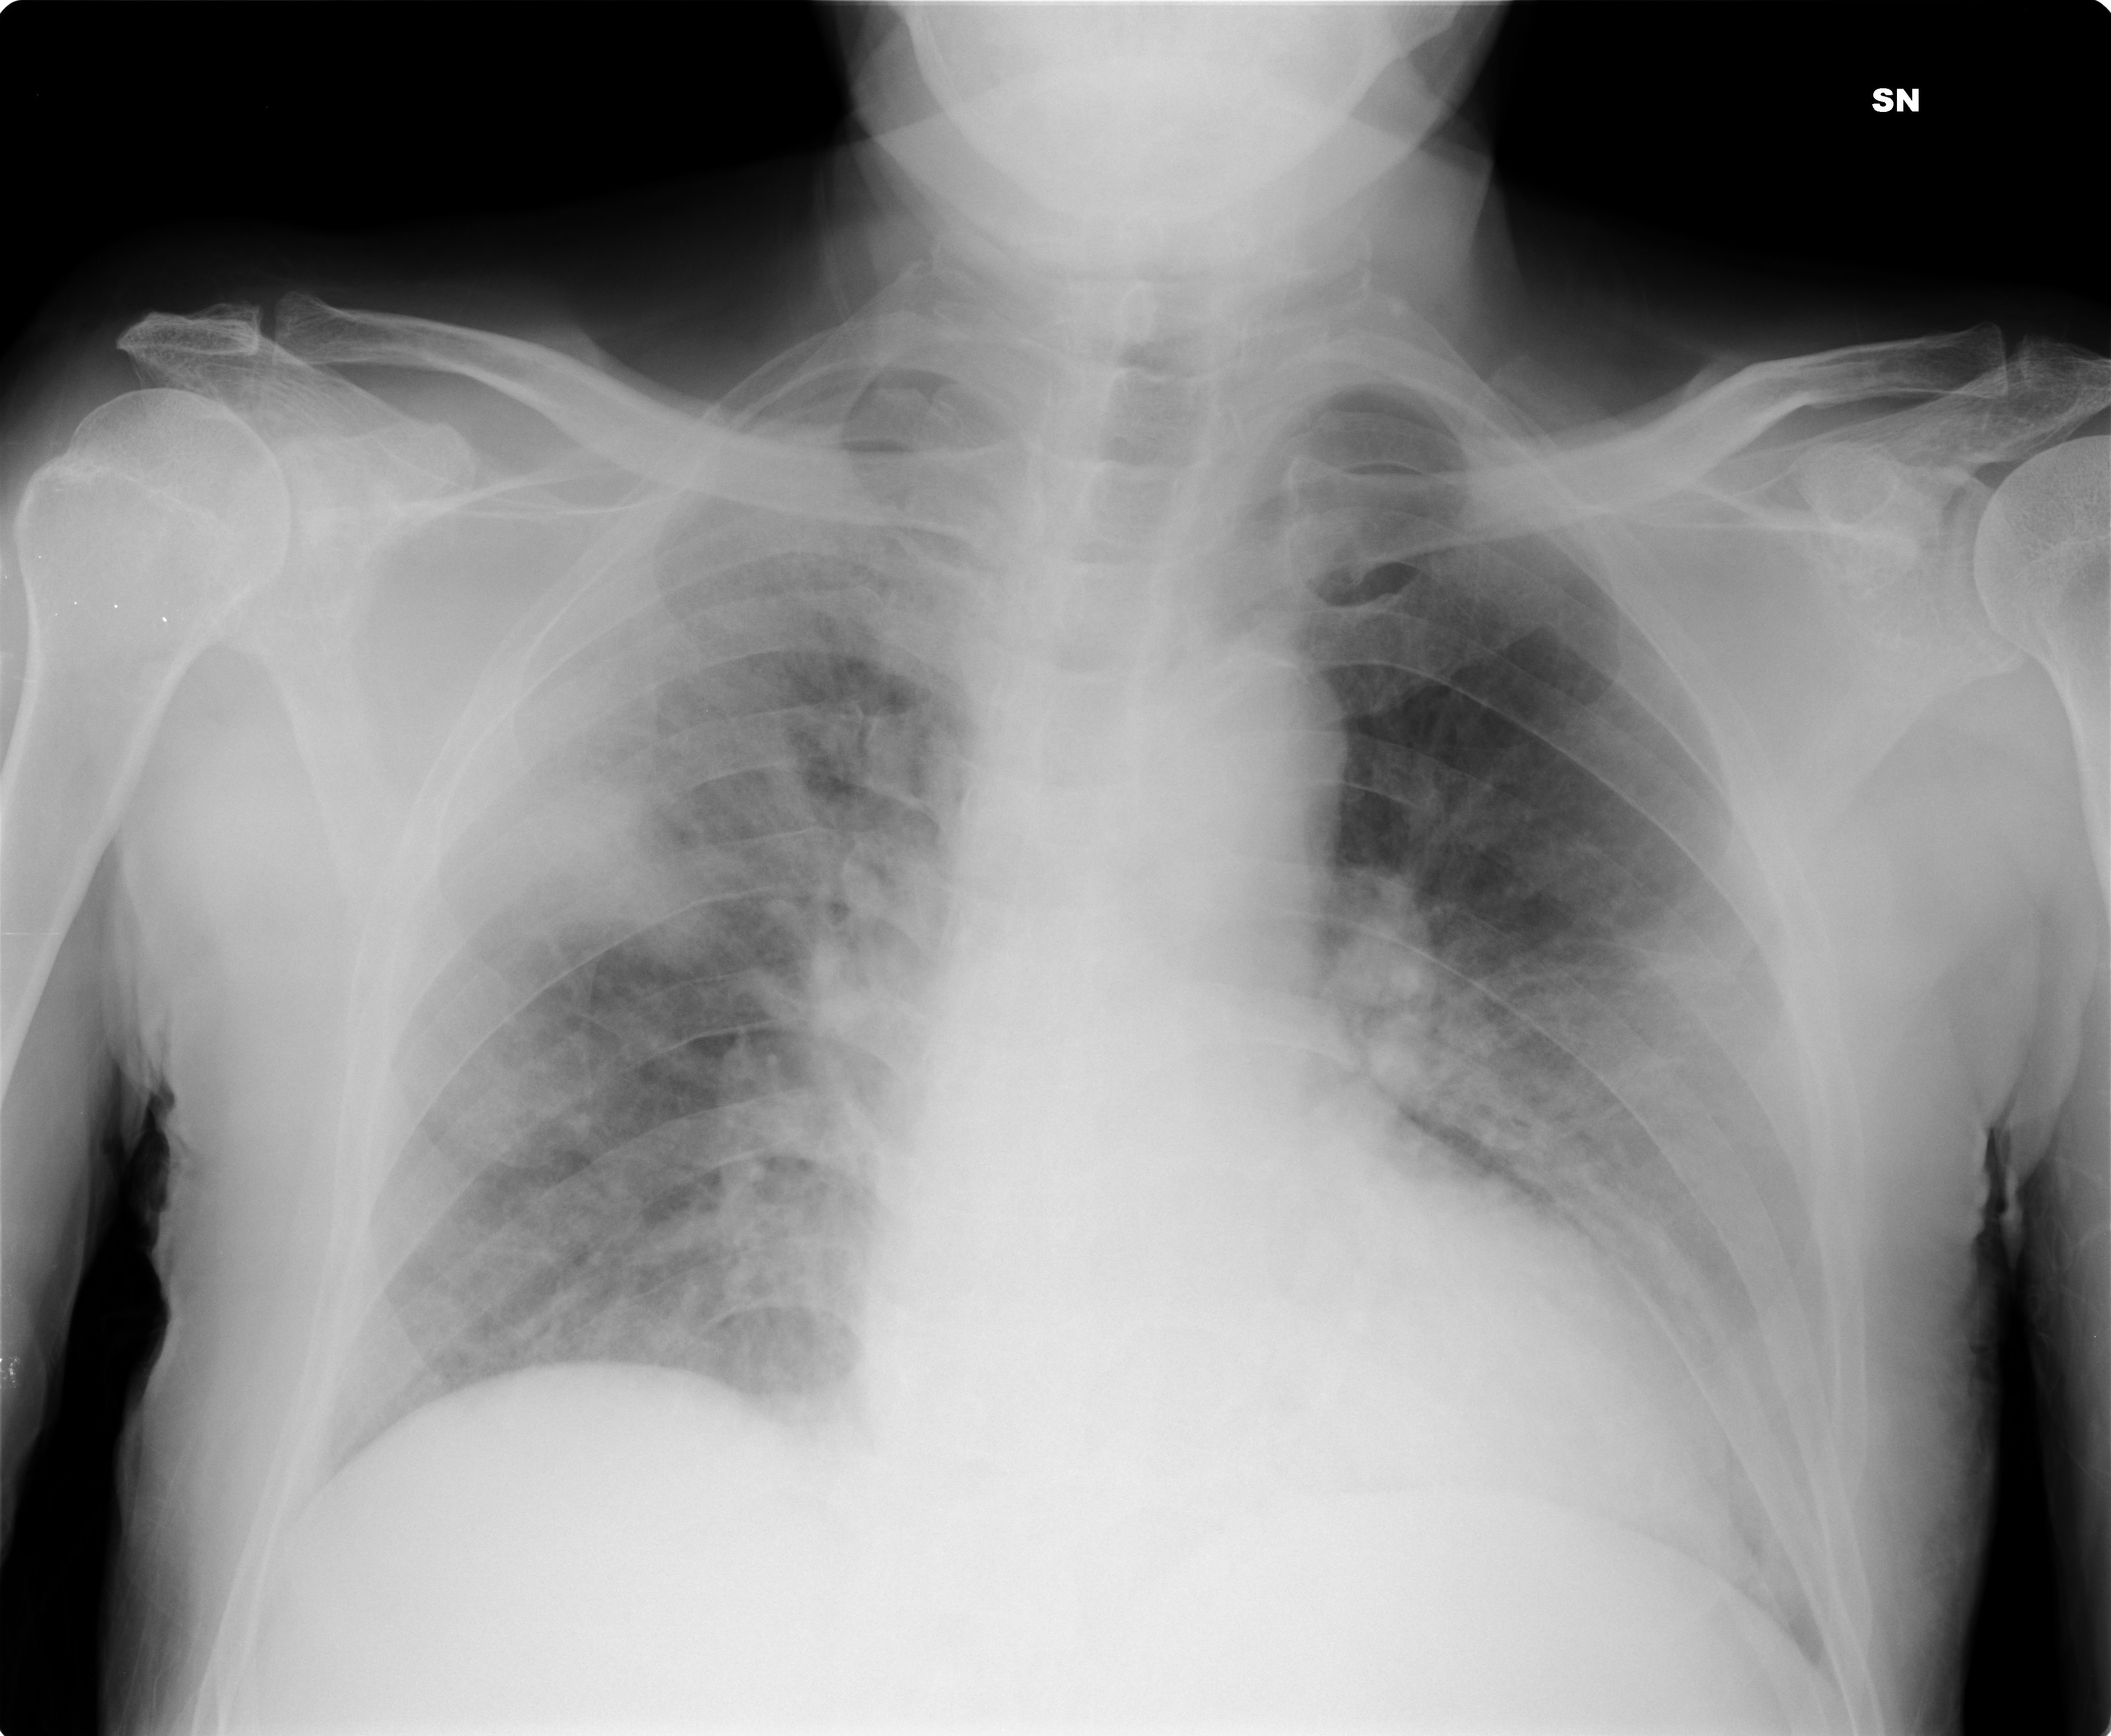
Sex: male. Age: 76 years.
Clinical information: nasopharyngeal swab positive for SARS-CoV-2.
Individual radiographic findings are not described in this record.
Chest X-ray (CXR).
Radiologists classed the examination as showing a radiological finding.